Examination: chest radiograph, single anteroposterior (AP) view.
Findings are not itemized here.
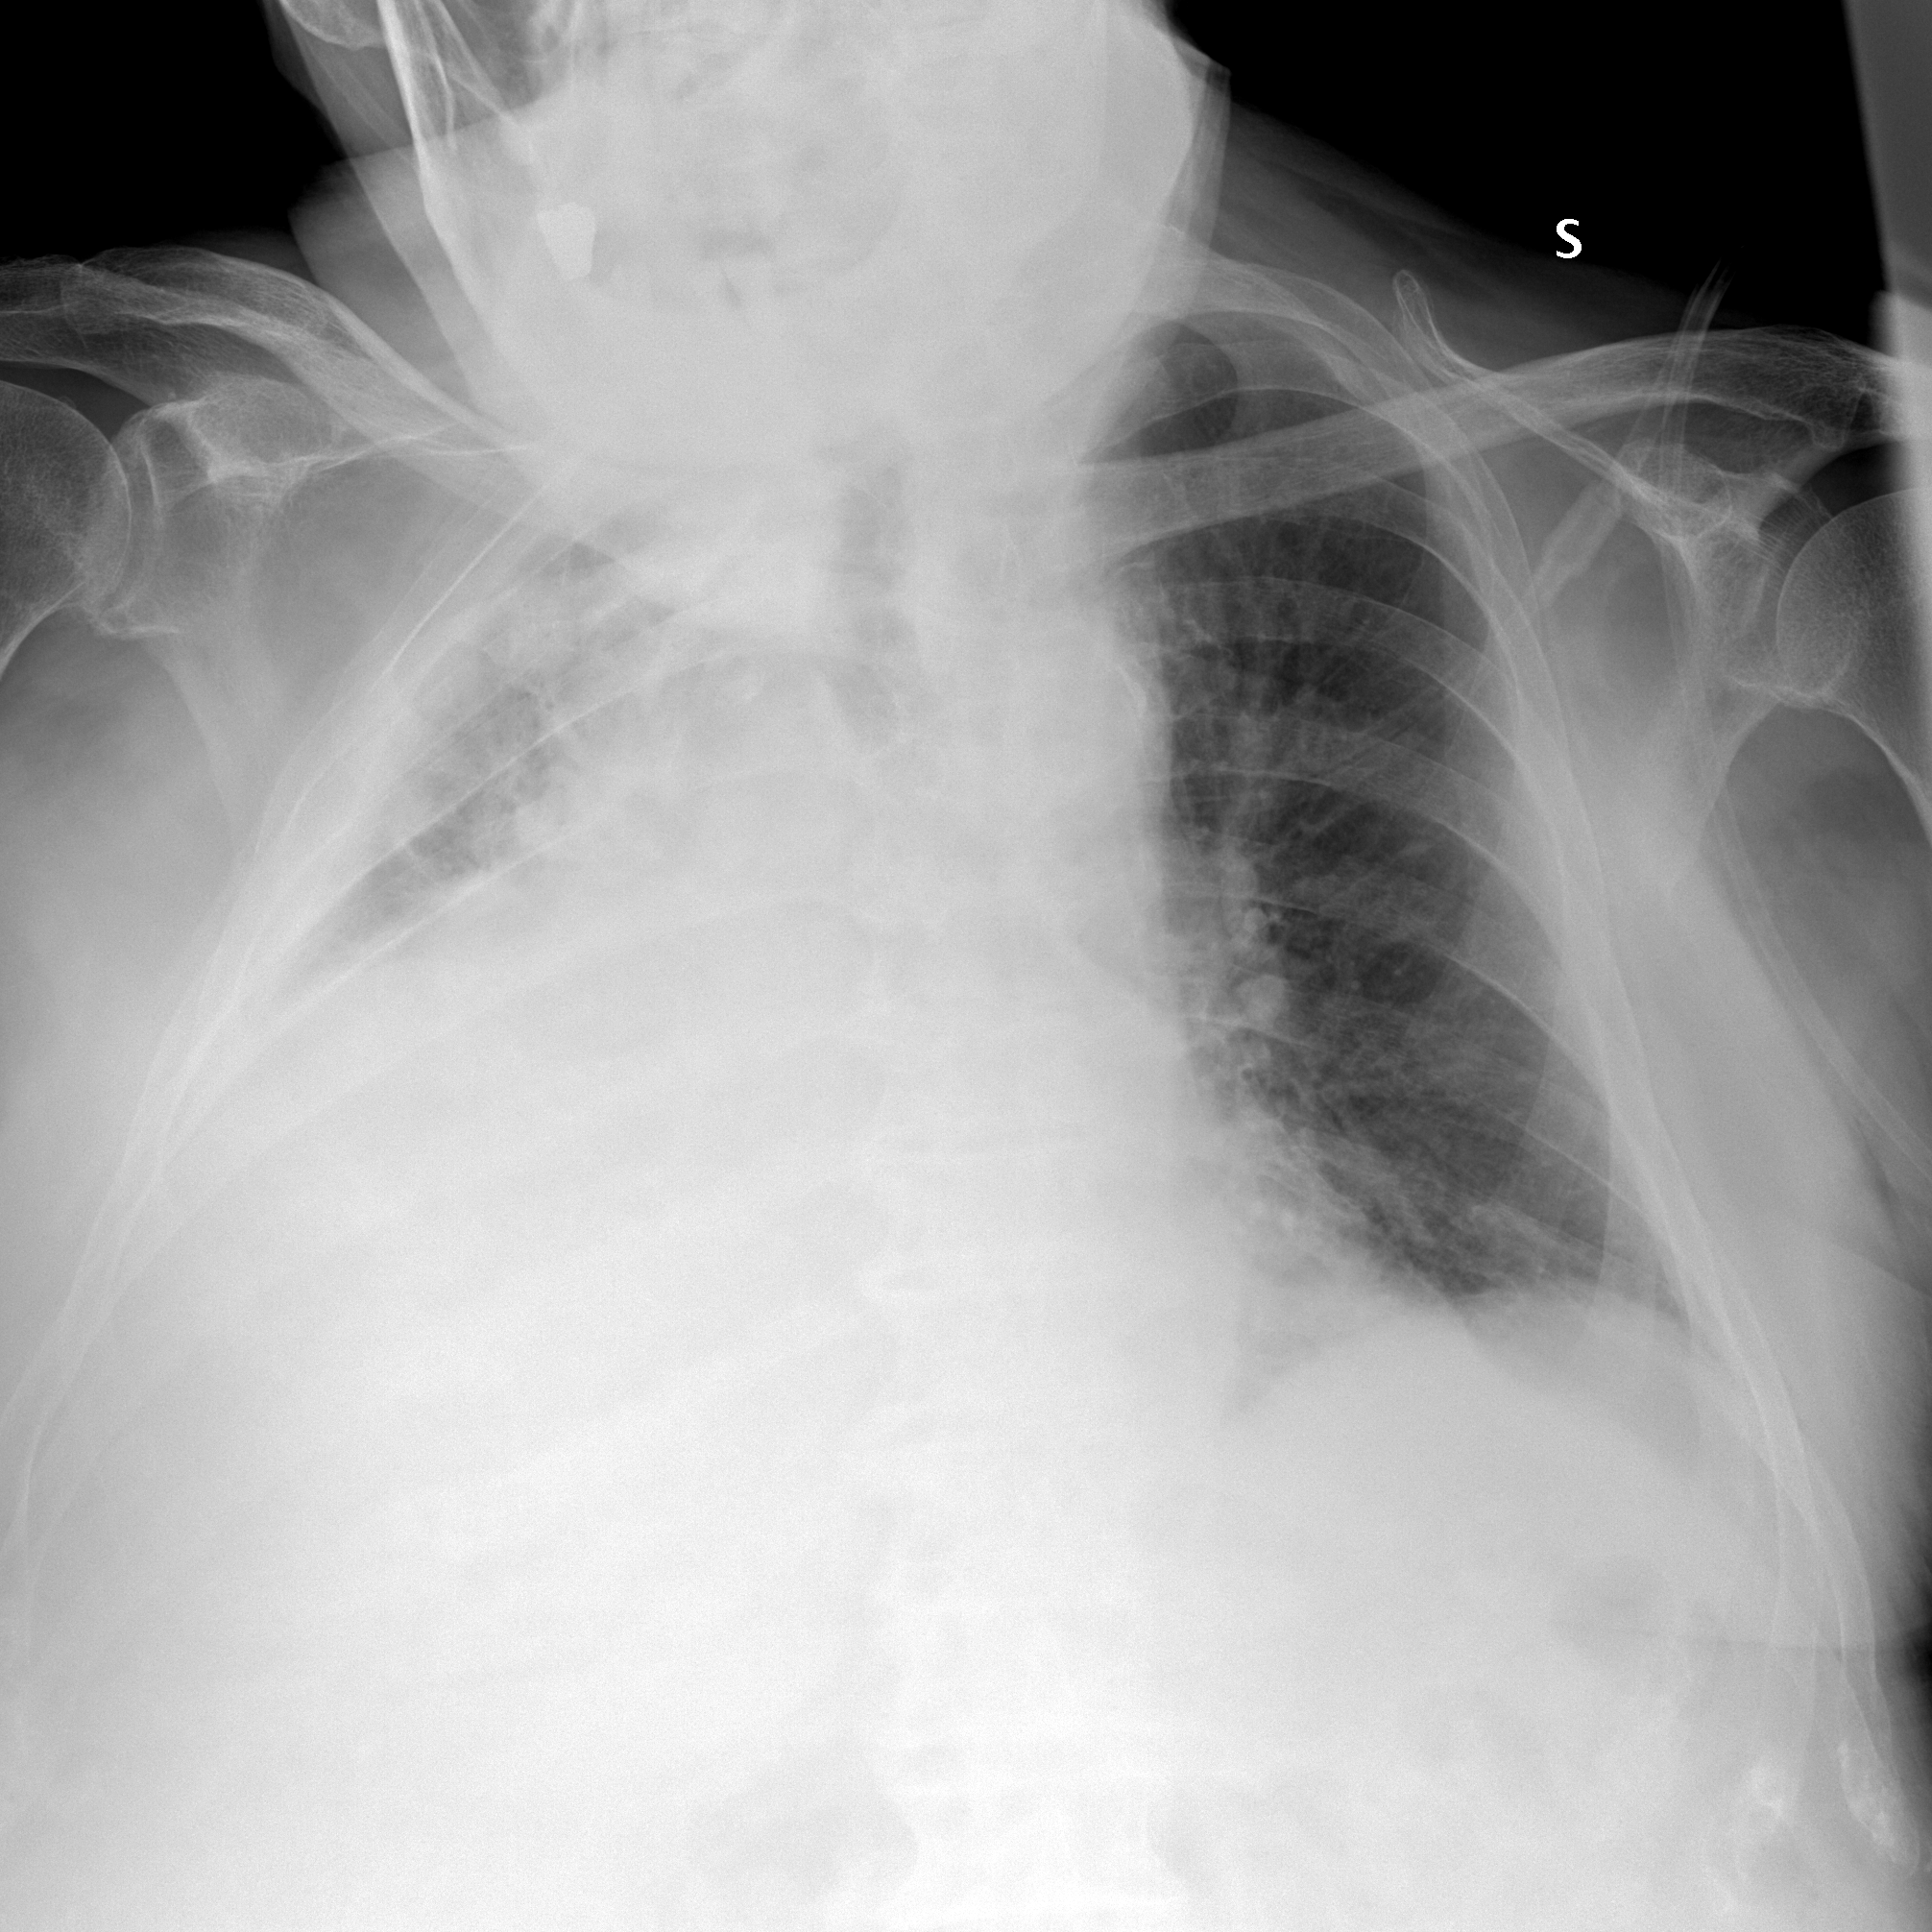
COVID-19 swab result:
Negative (virus not detected).
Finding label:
Radiological finding recorded.